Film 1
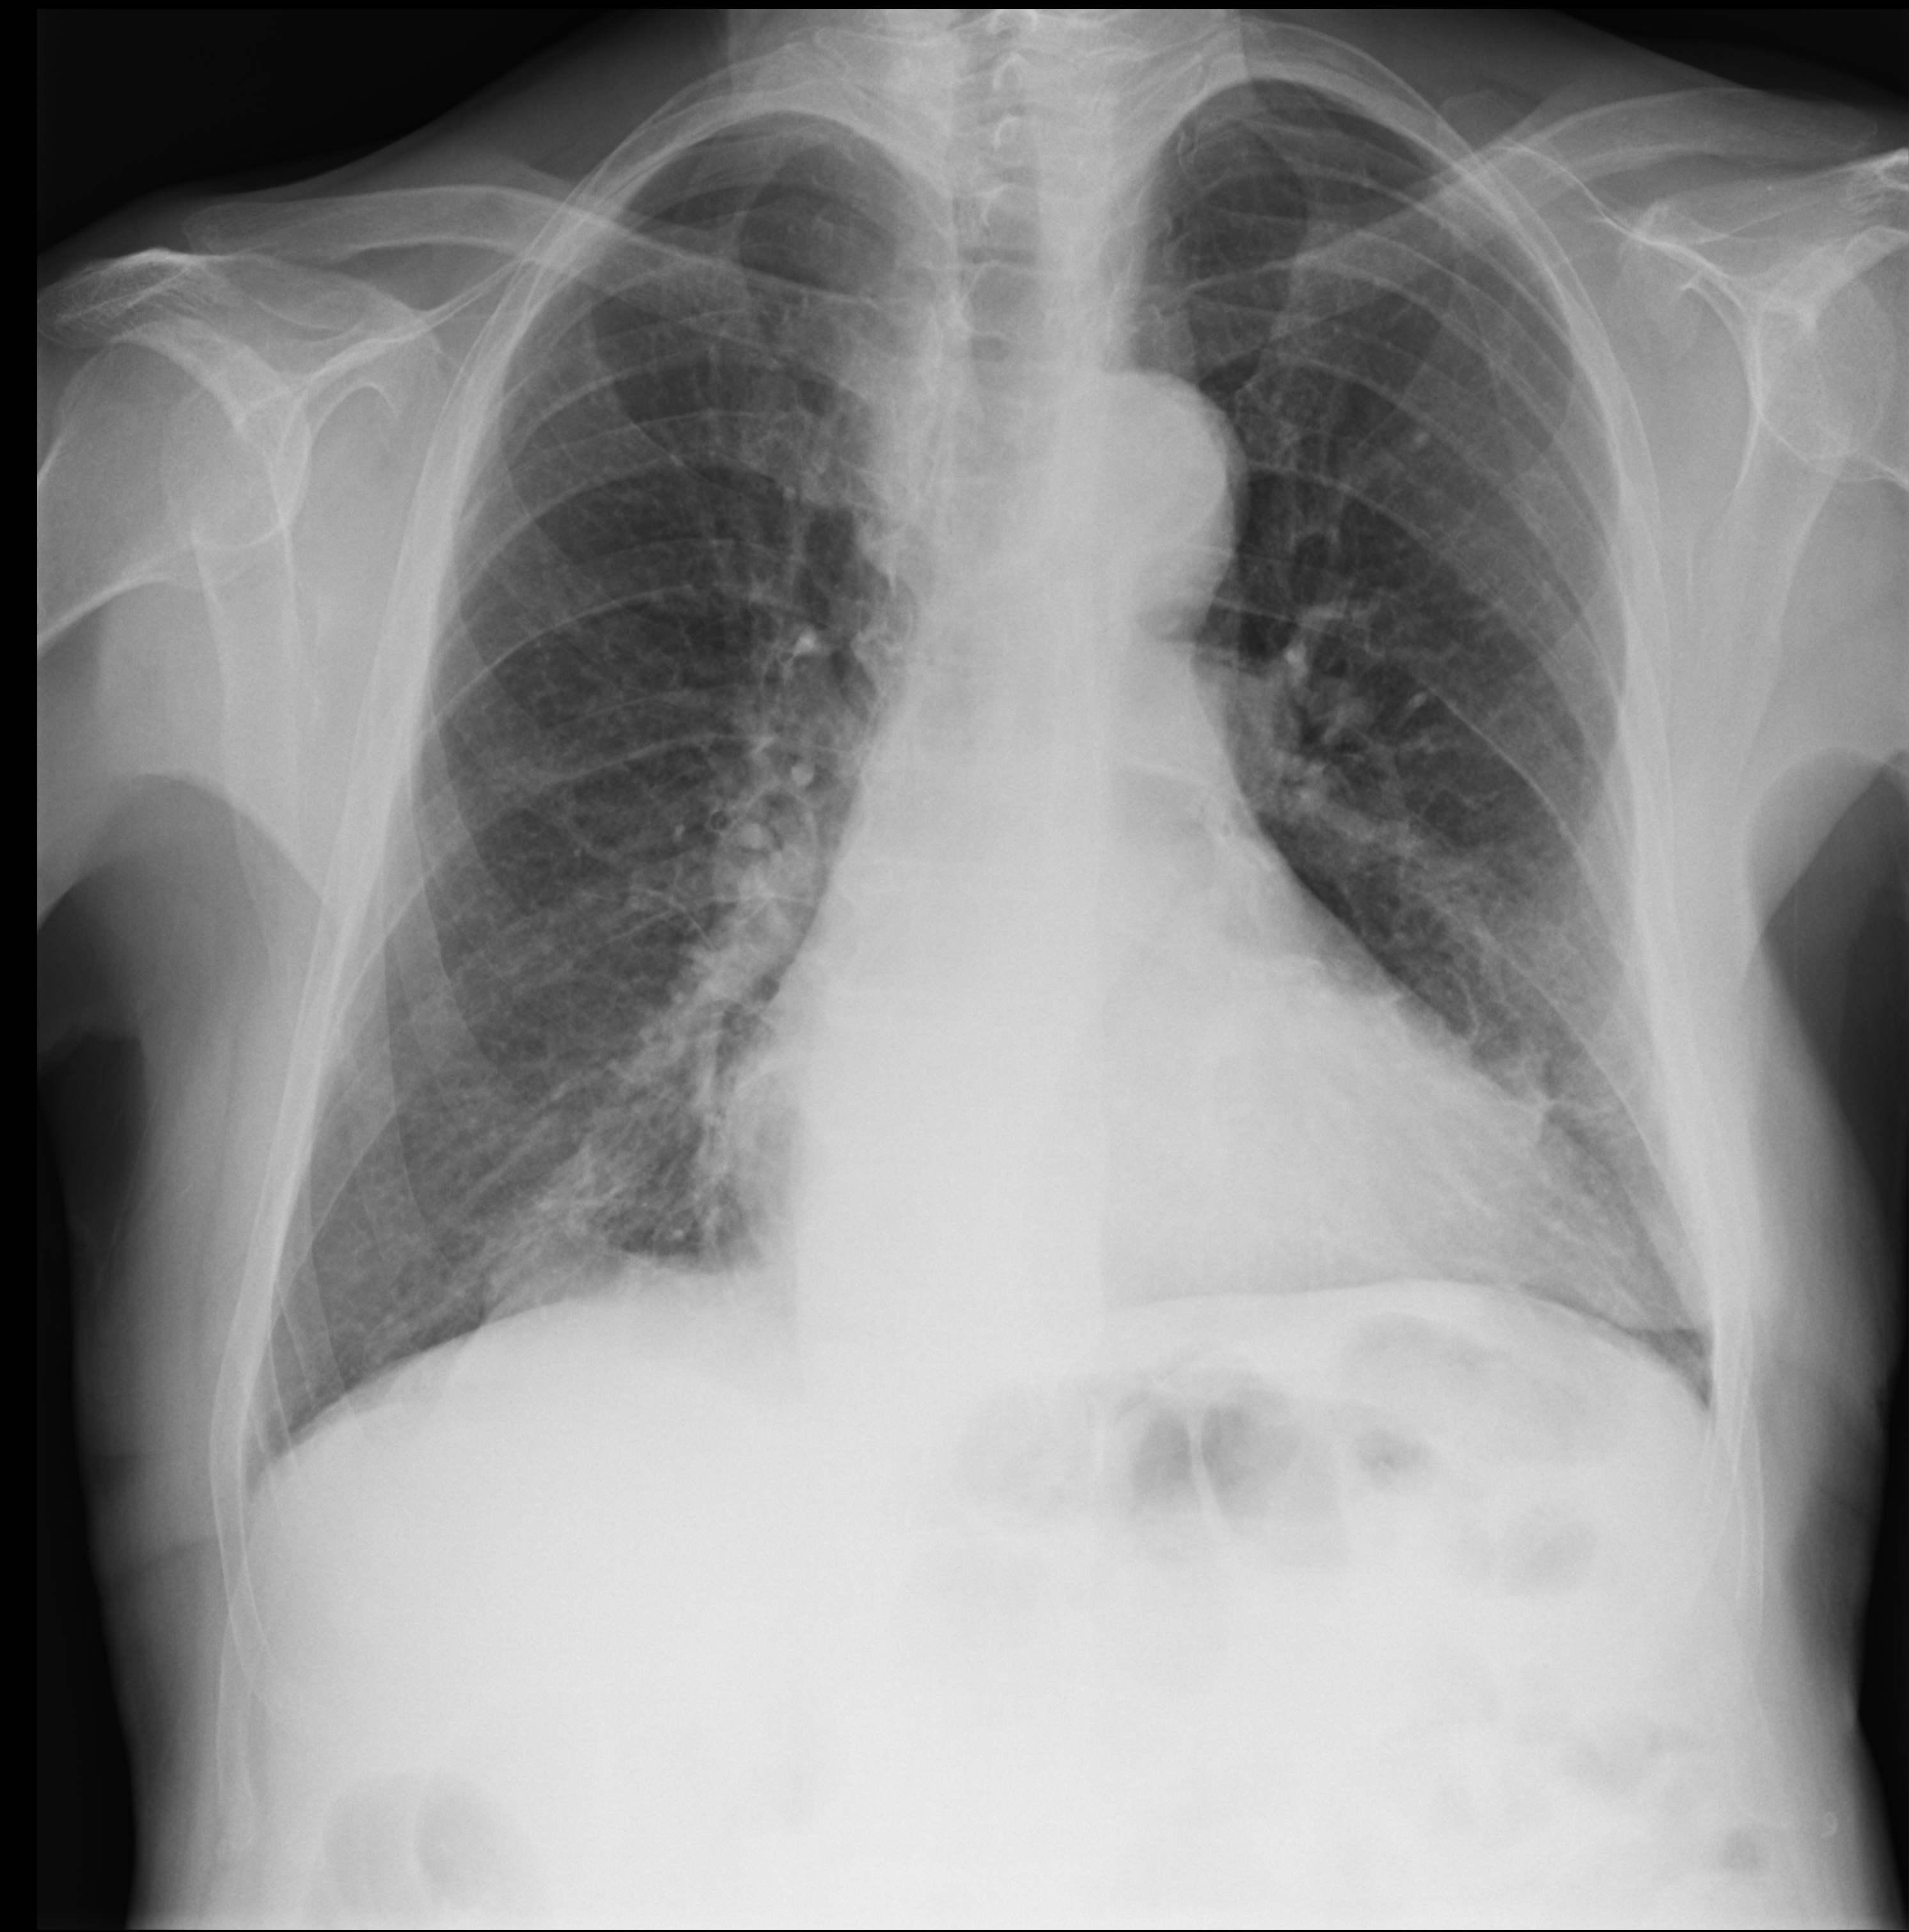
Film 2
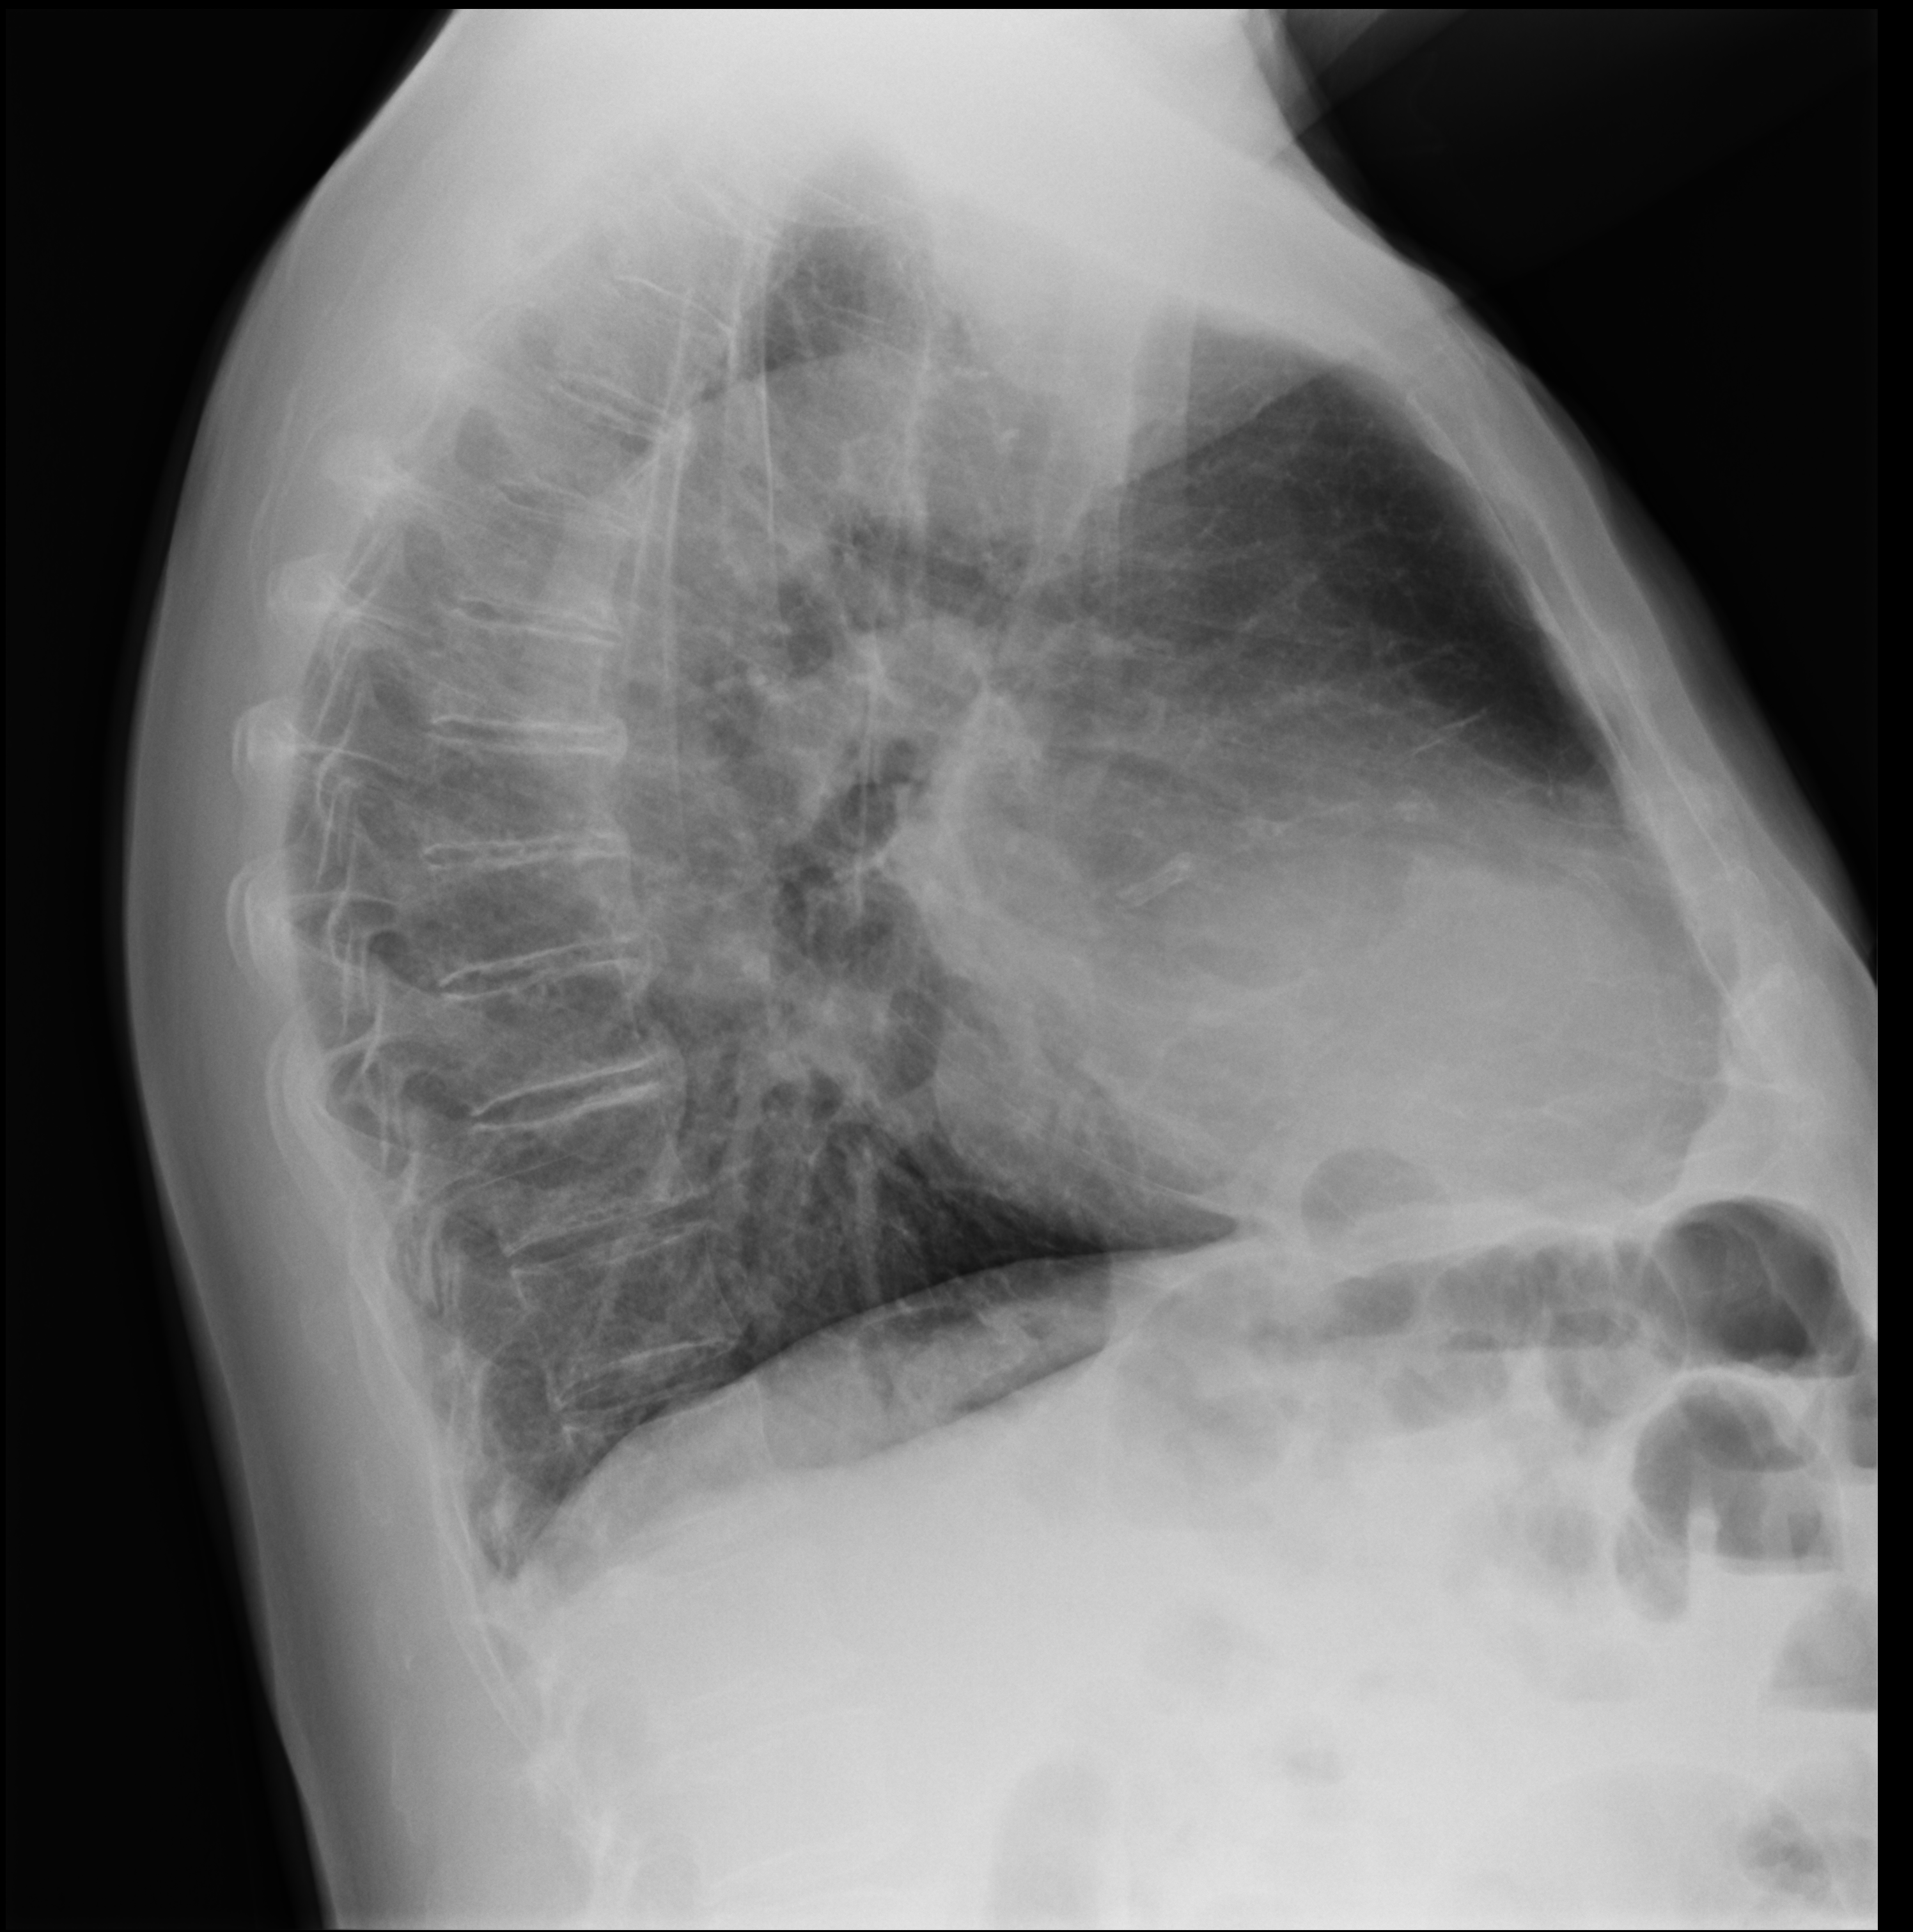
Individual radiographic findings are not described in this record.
Two chest films of the same patient: PA (Film 1), lateral (Film 2).
The patient's COVID-19 swab test came back negative.
An abnormal finding was recorded.